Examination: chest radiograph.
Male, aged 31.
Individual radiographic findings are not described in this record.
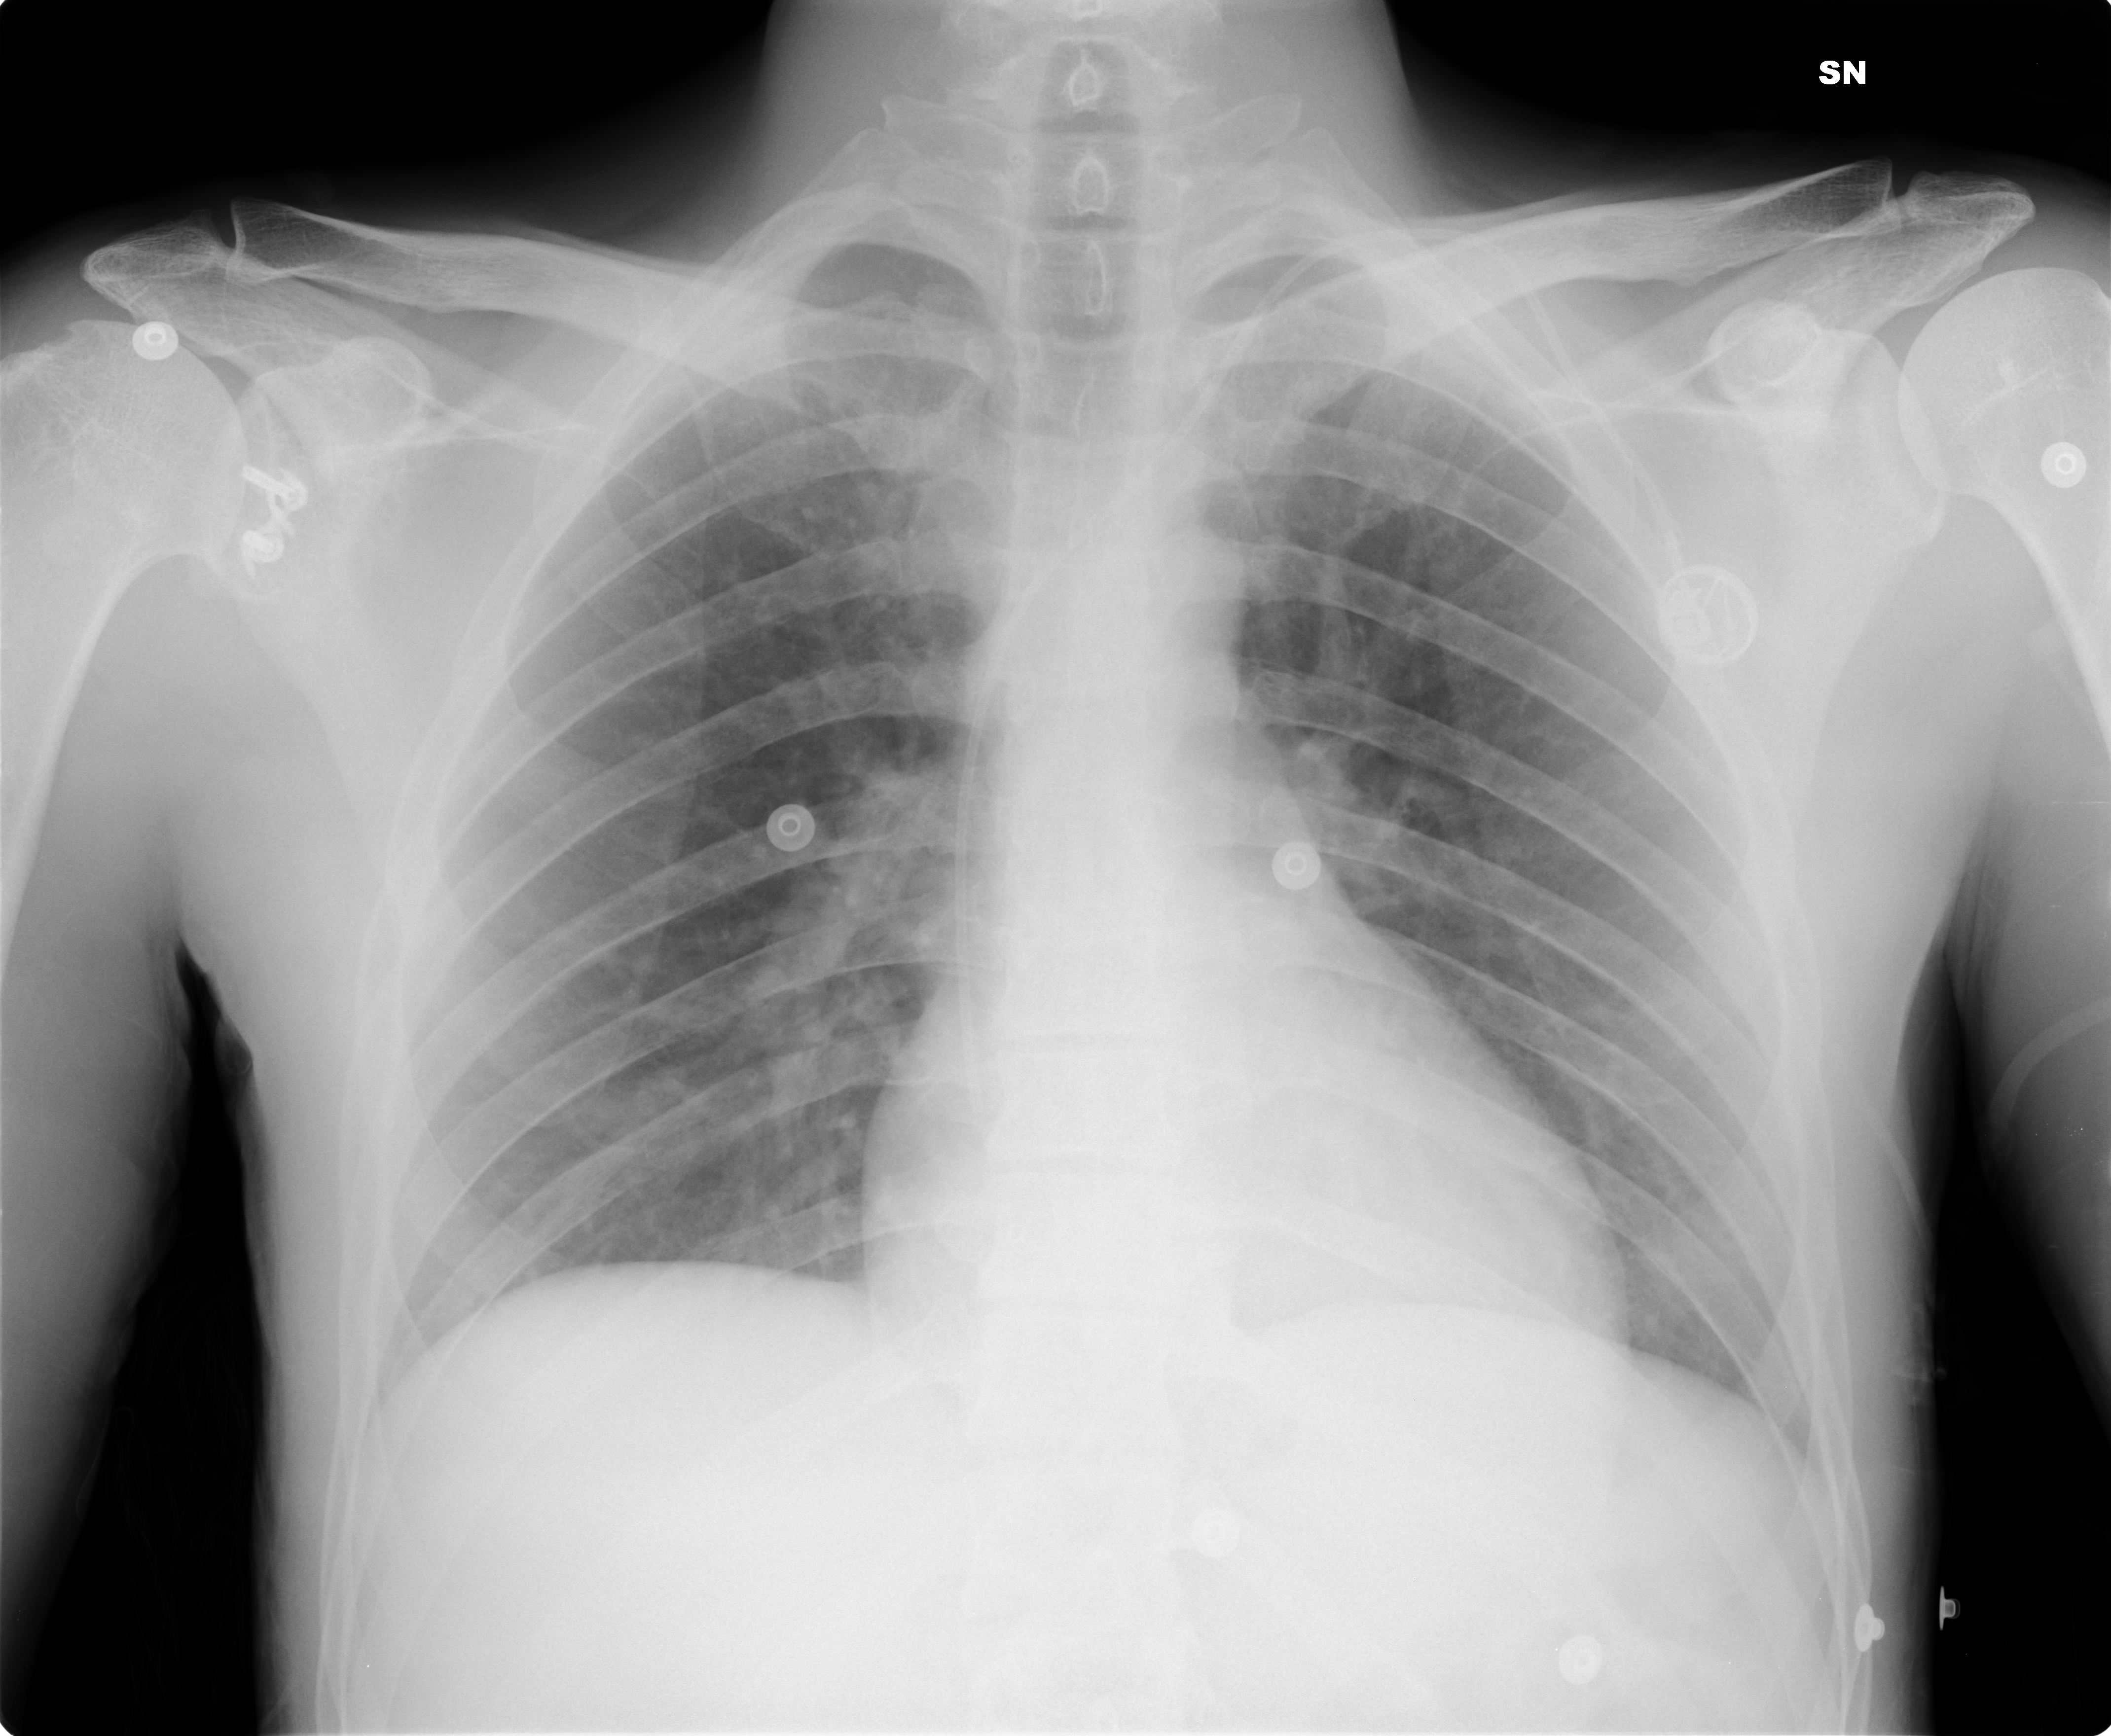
LABORATORY (SARS-CoV-2, nasopharyngeal swab):
Negative (virus not detected).
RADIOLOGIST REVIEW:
No apparent lung pathology.